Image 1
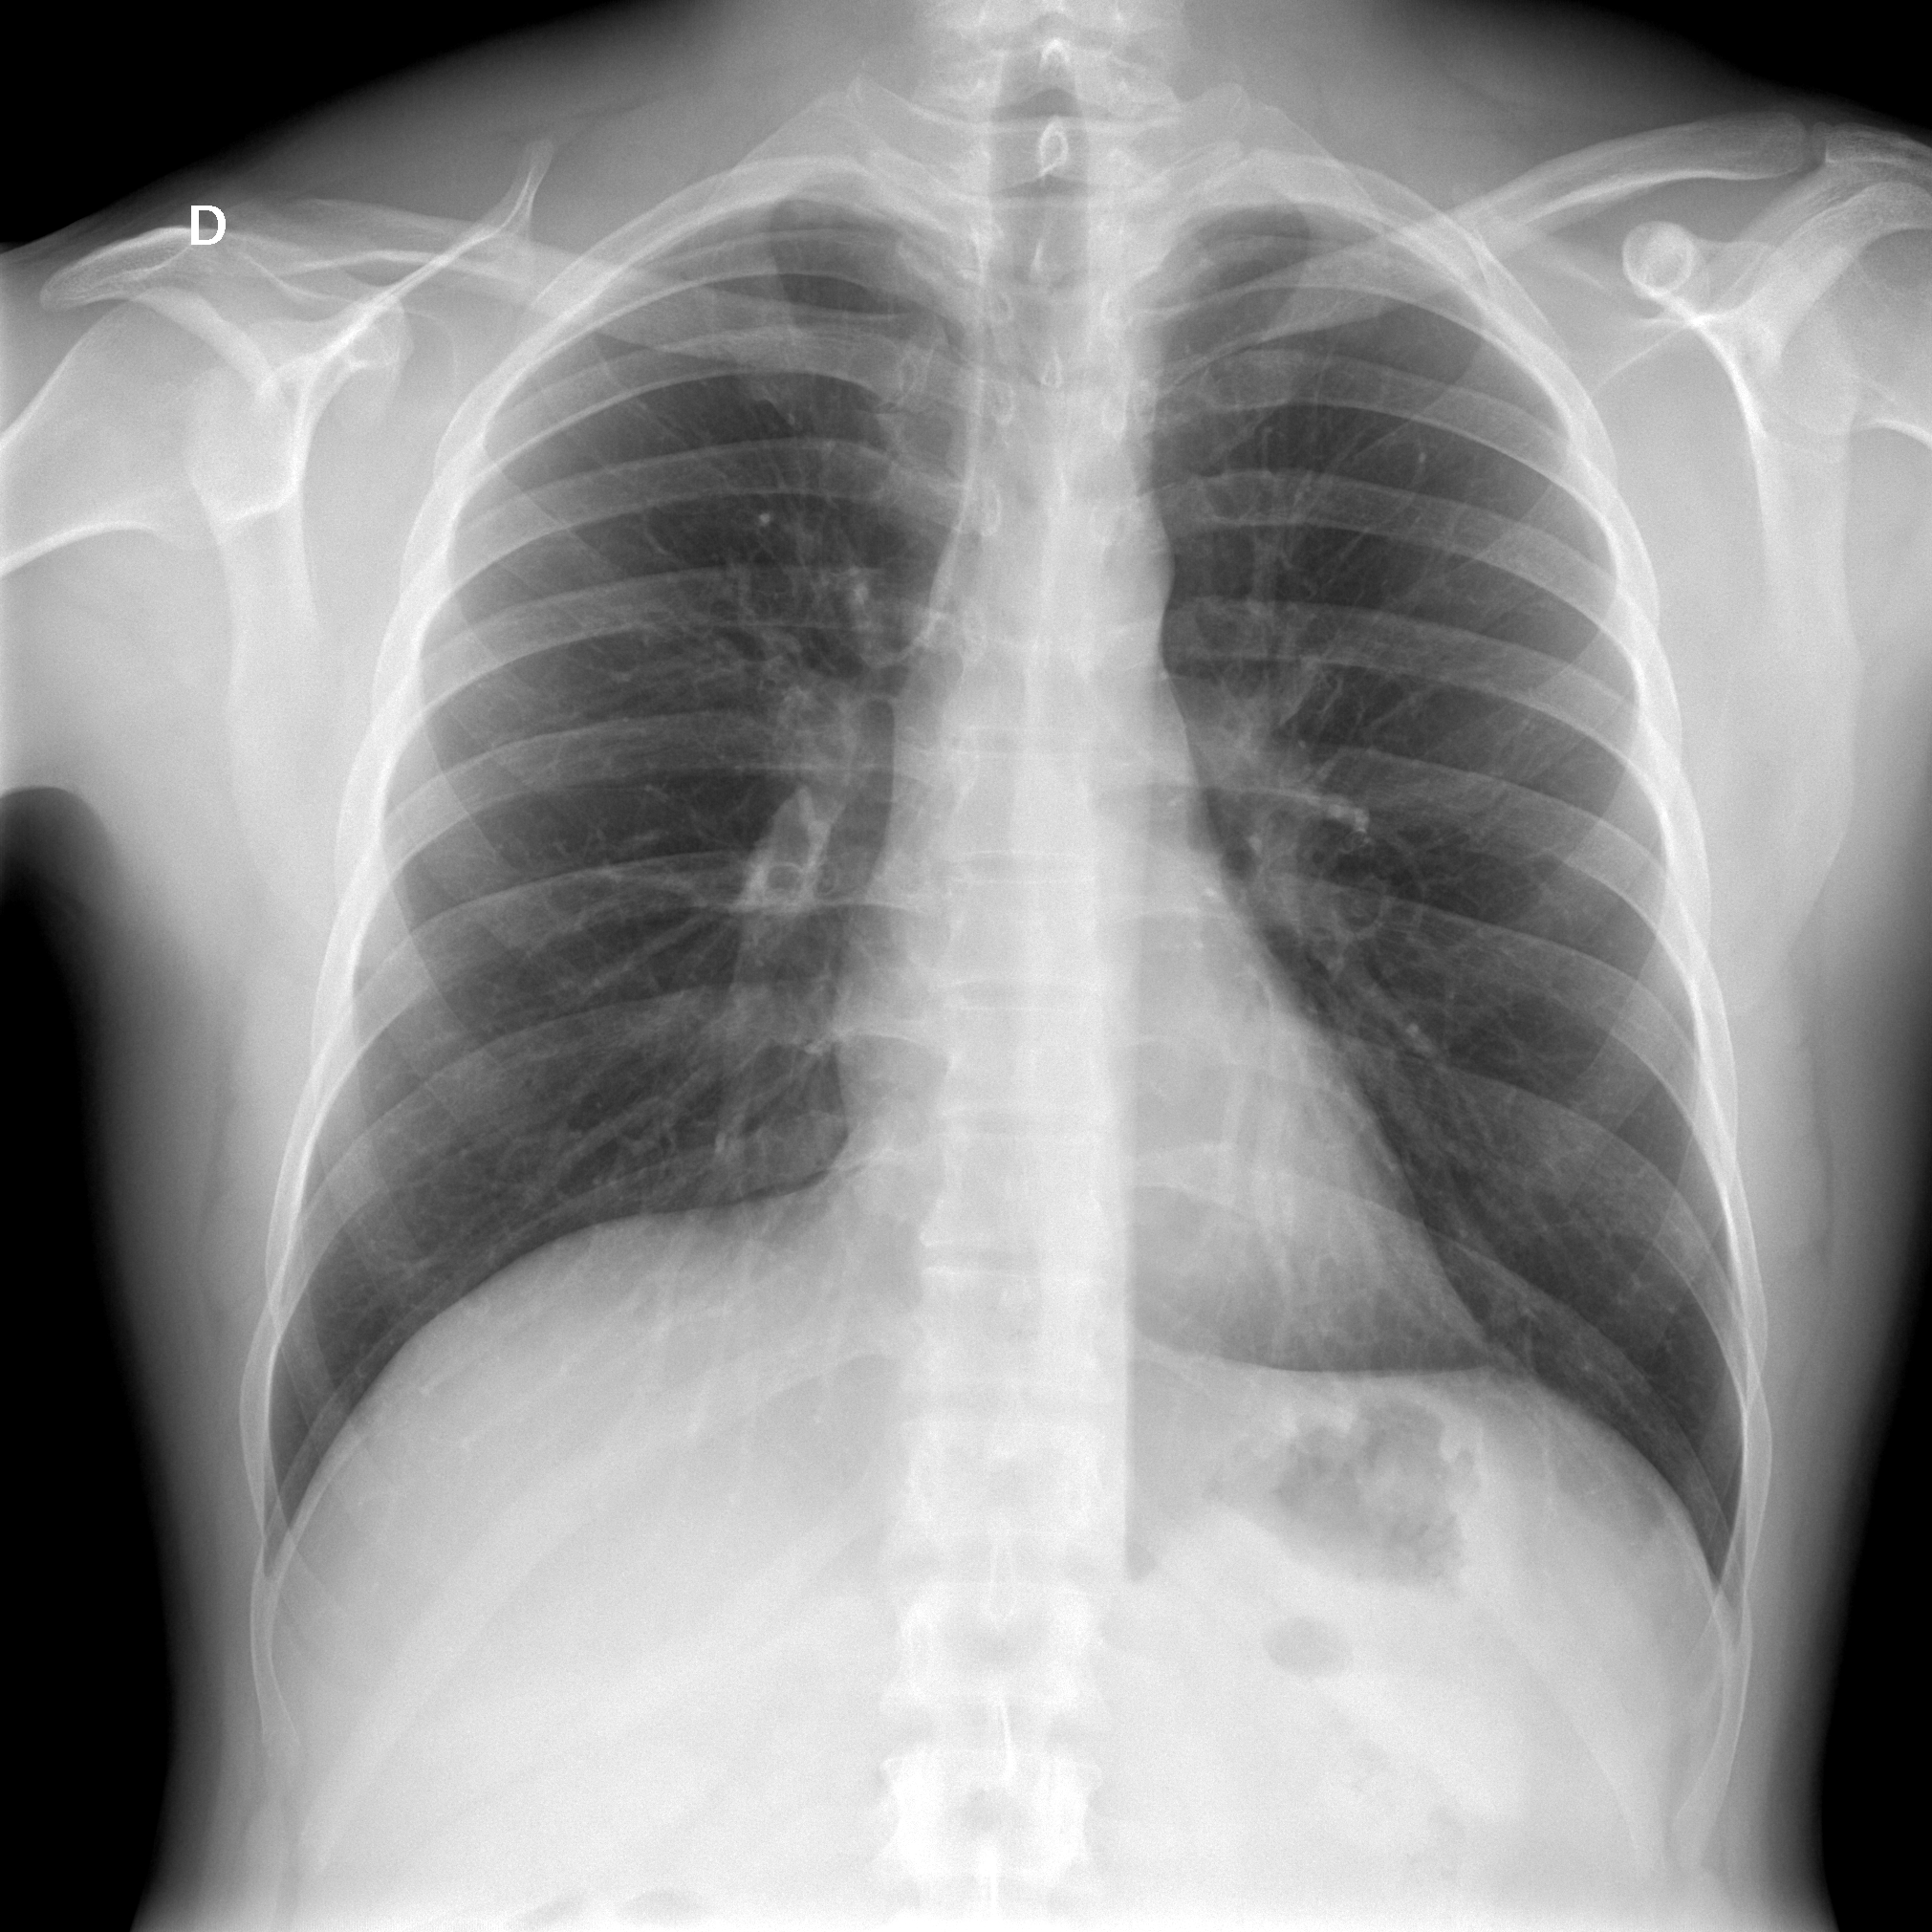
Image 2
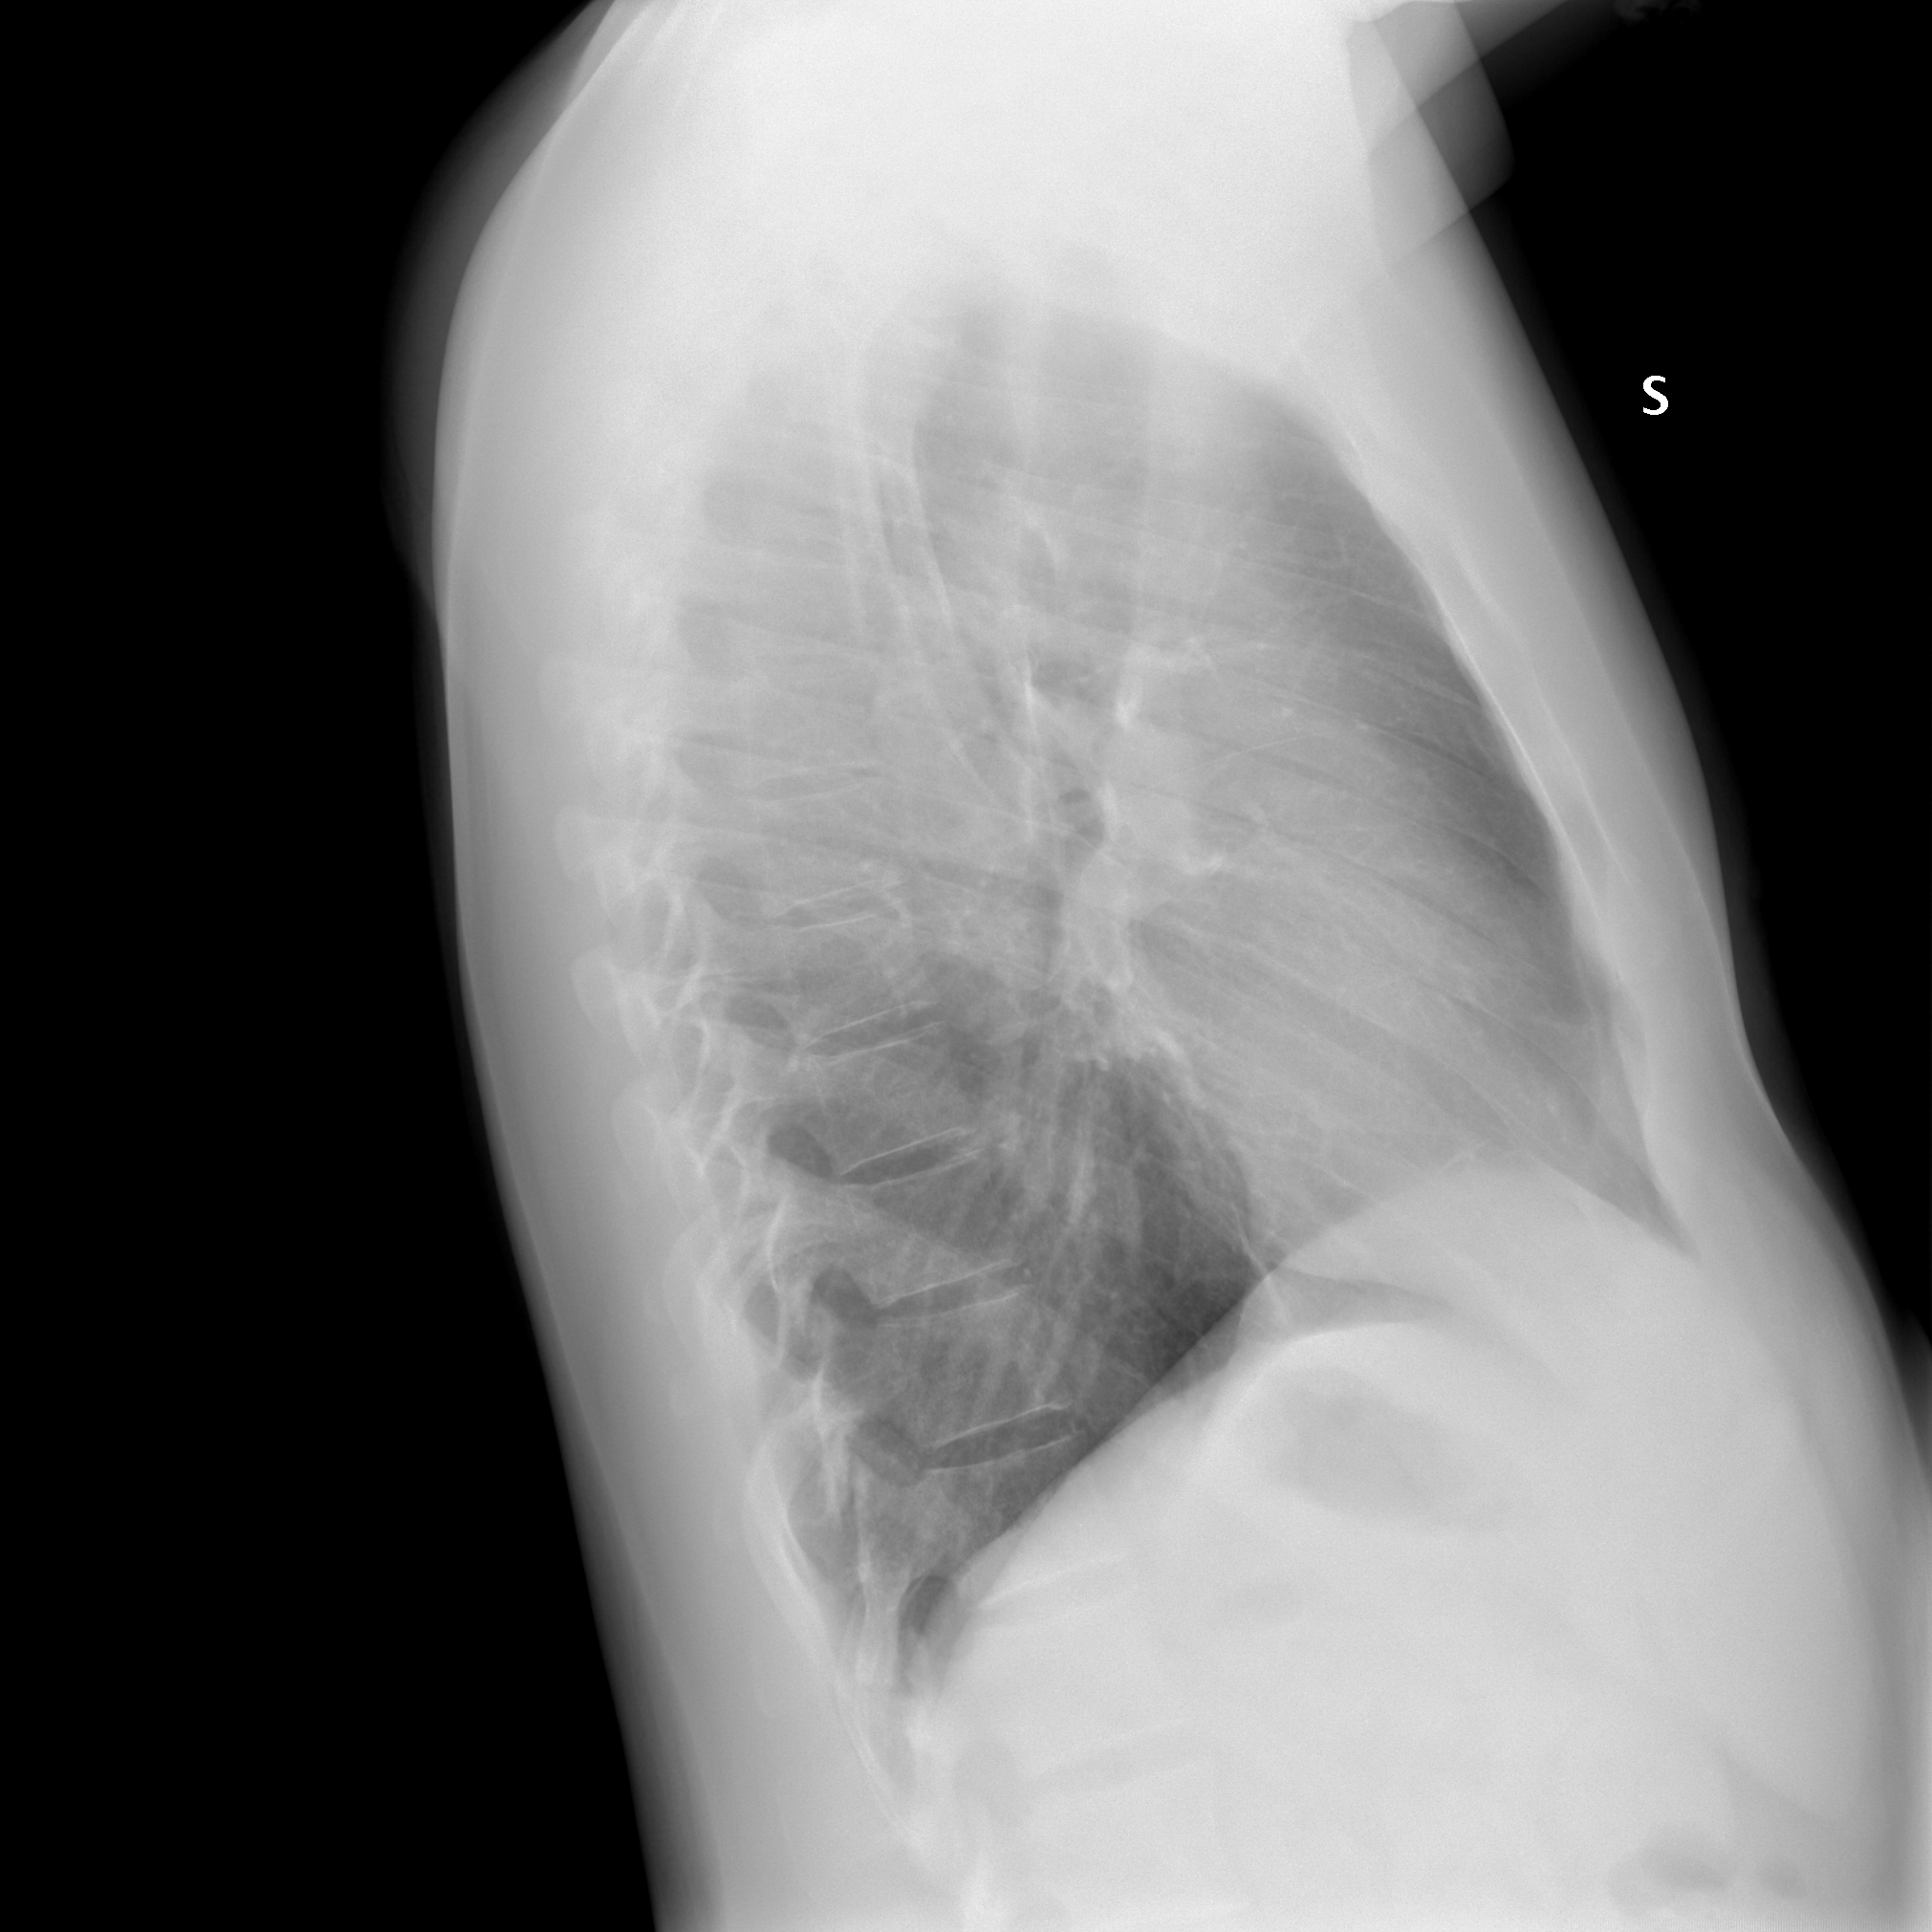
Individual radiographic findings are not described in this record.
Two chest films of the same patient: PA (Image 1), lateral (Image 2).
Laboratory testing of a nasopharyngeal swab was negative for SARS-CoV-2.
According to the record, there is no apparent lung pathology.